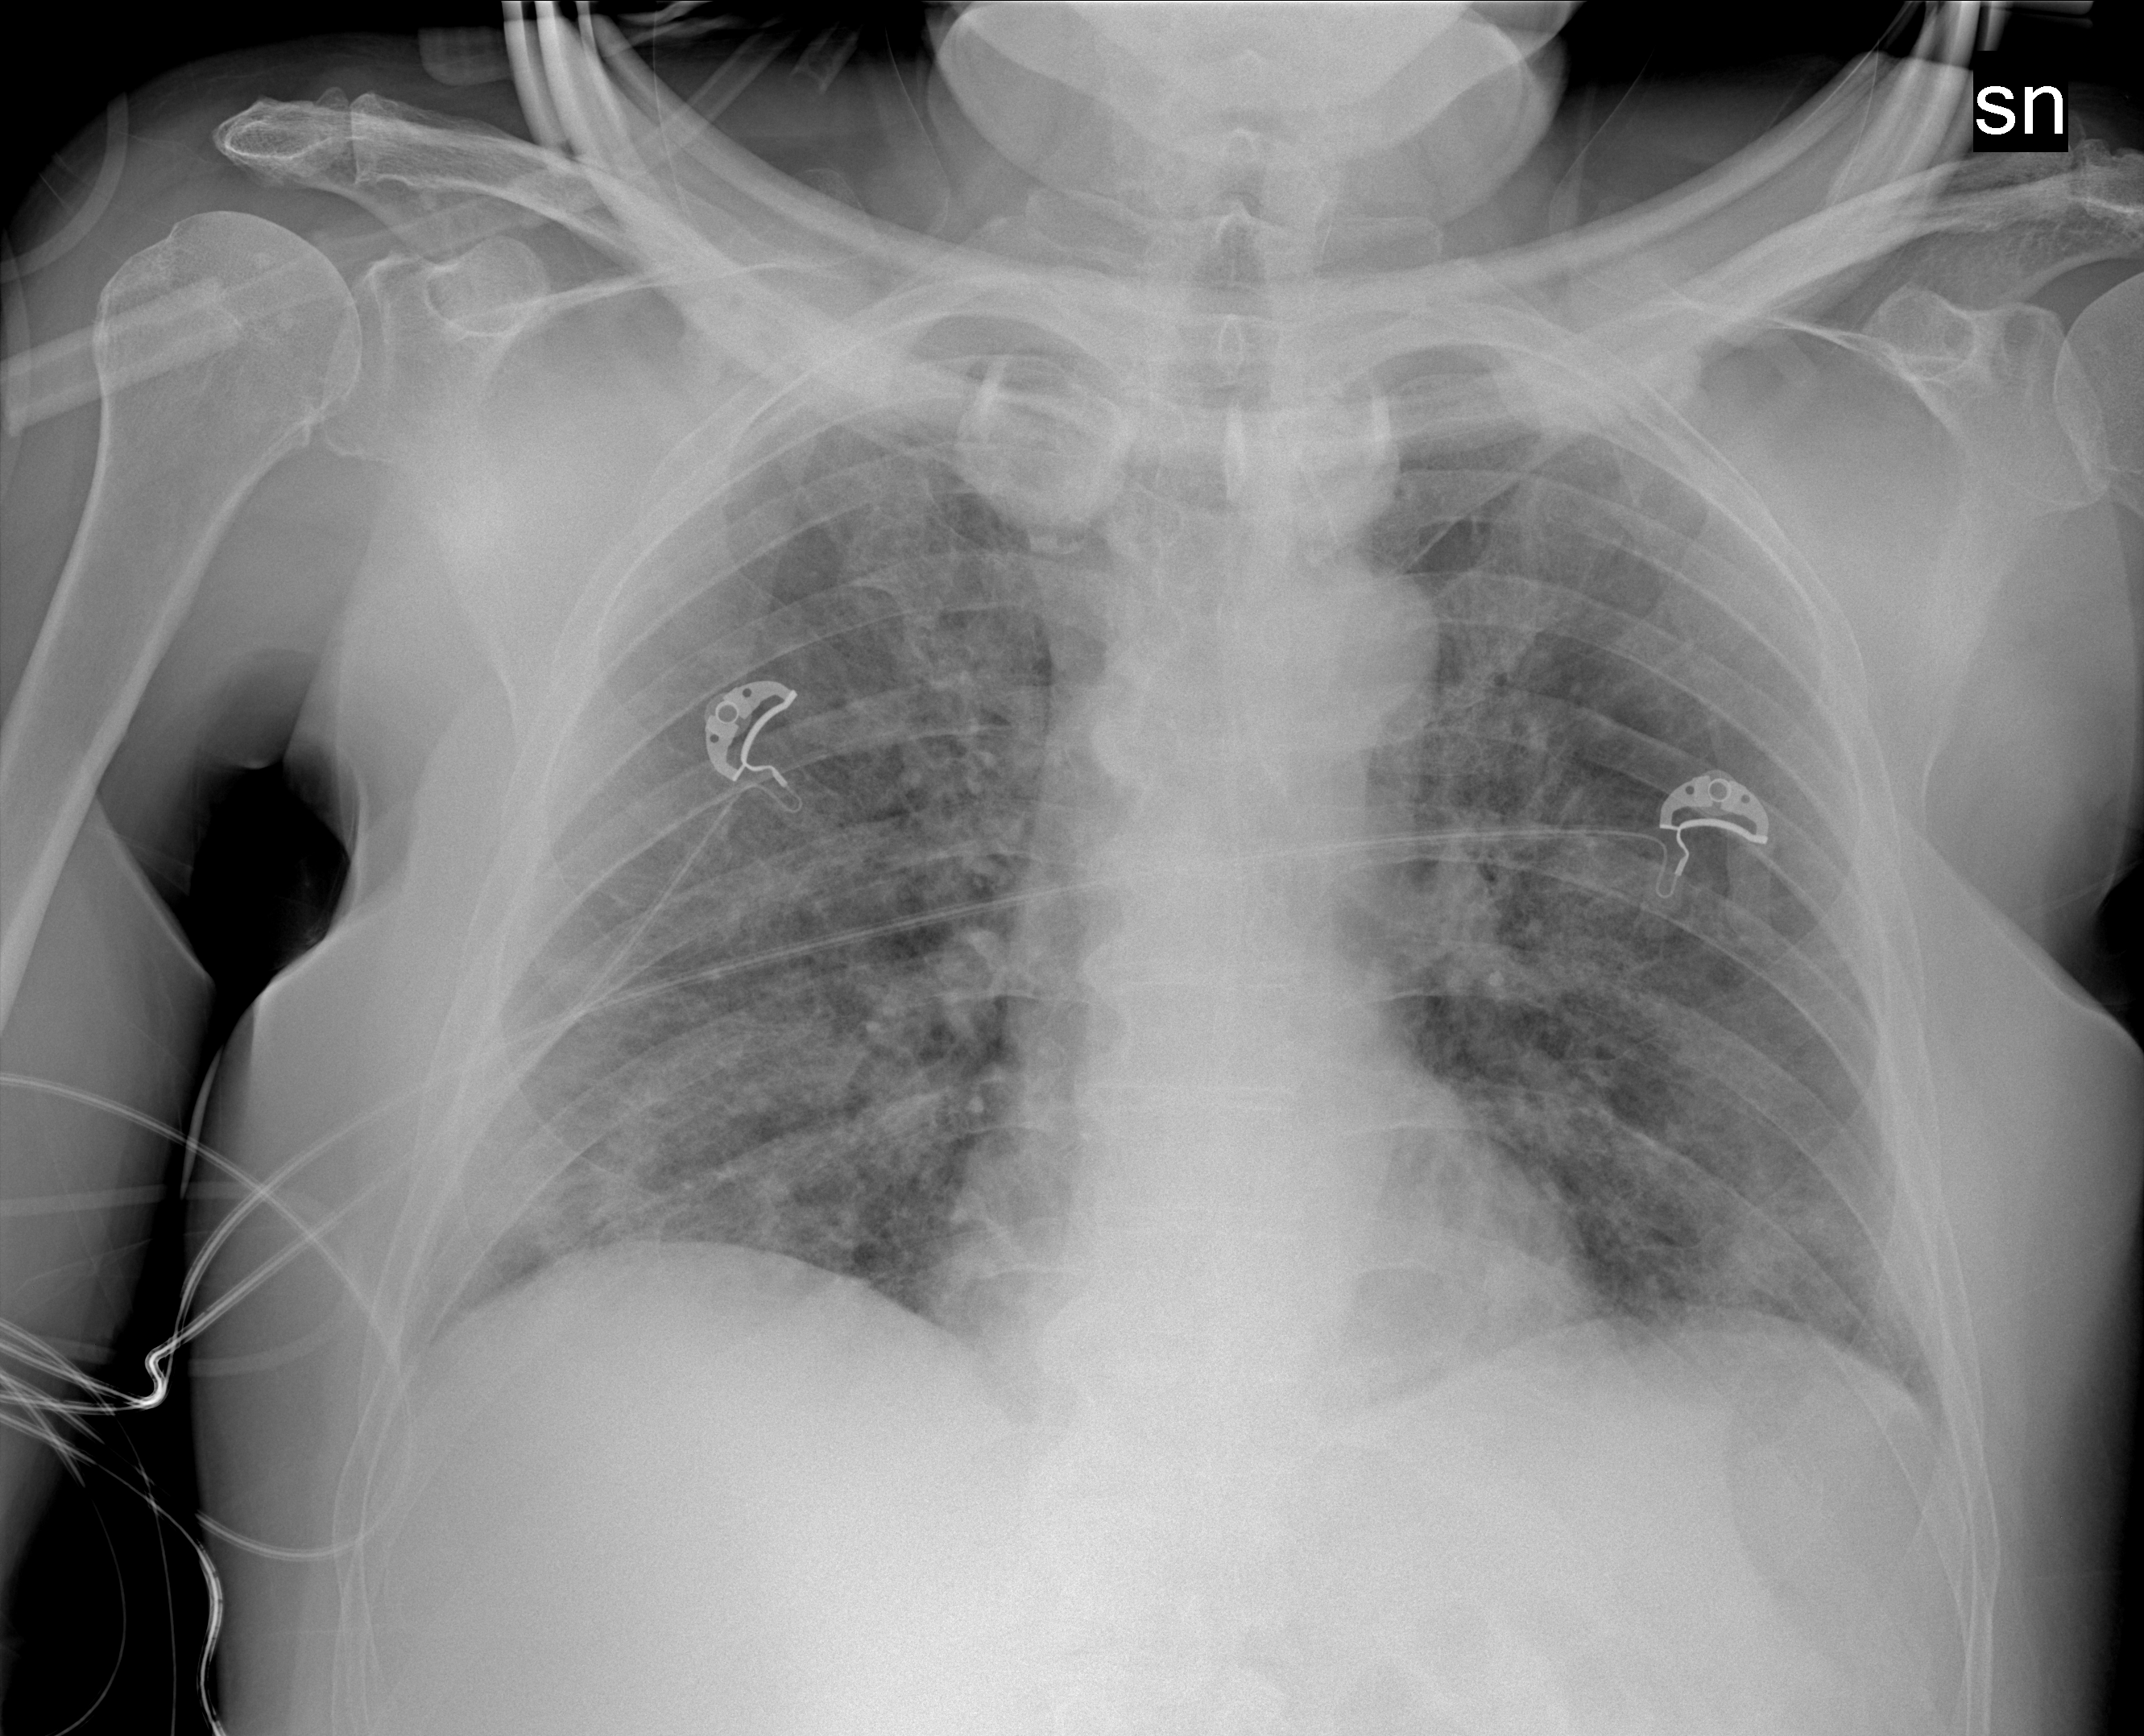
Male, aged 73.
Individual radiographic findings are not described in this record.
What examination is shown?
Plain film of the chest, anteroposterior (AP) view.
A nasopharyngeal swab confirmed SARS-CoV-2 infection in this patient.
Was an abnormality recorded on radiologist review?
Yes. Radiologists recorded an abnormal finding.